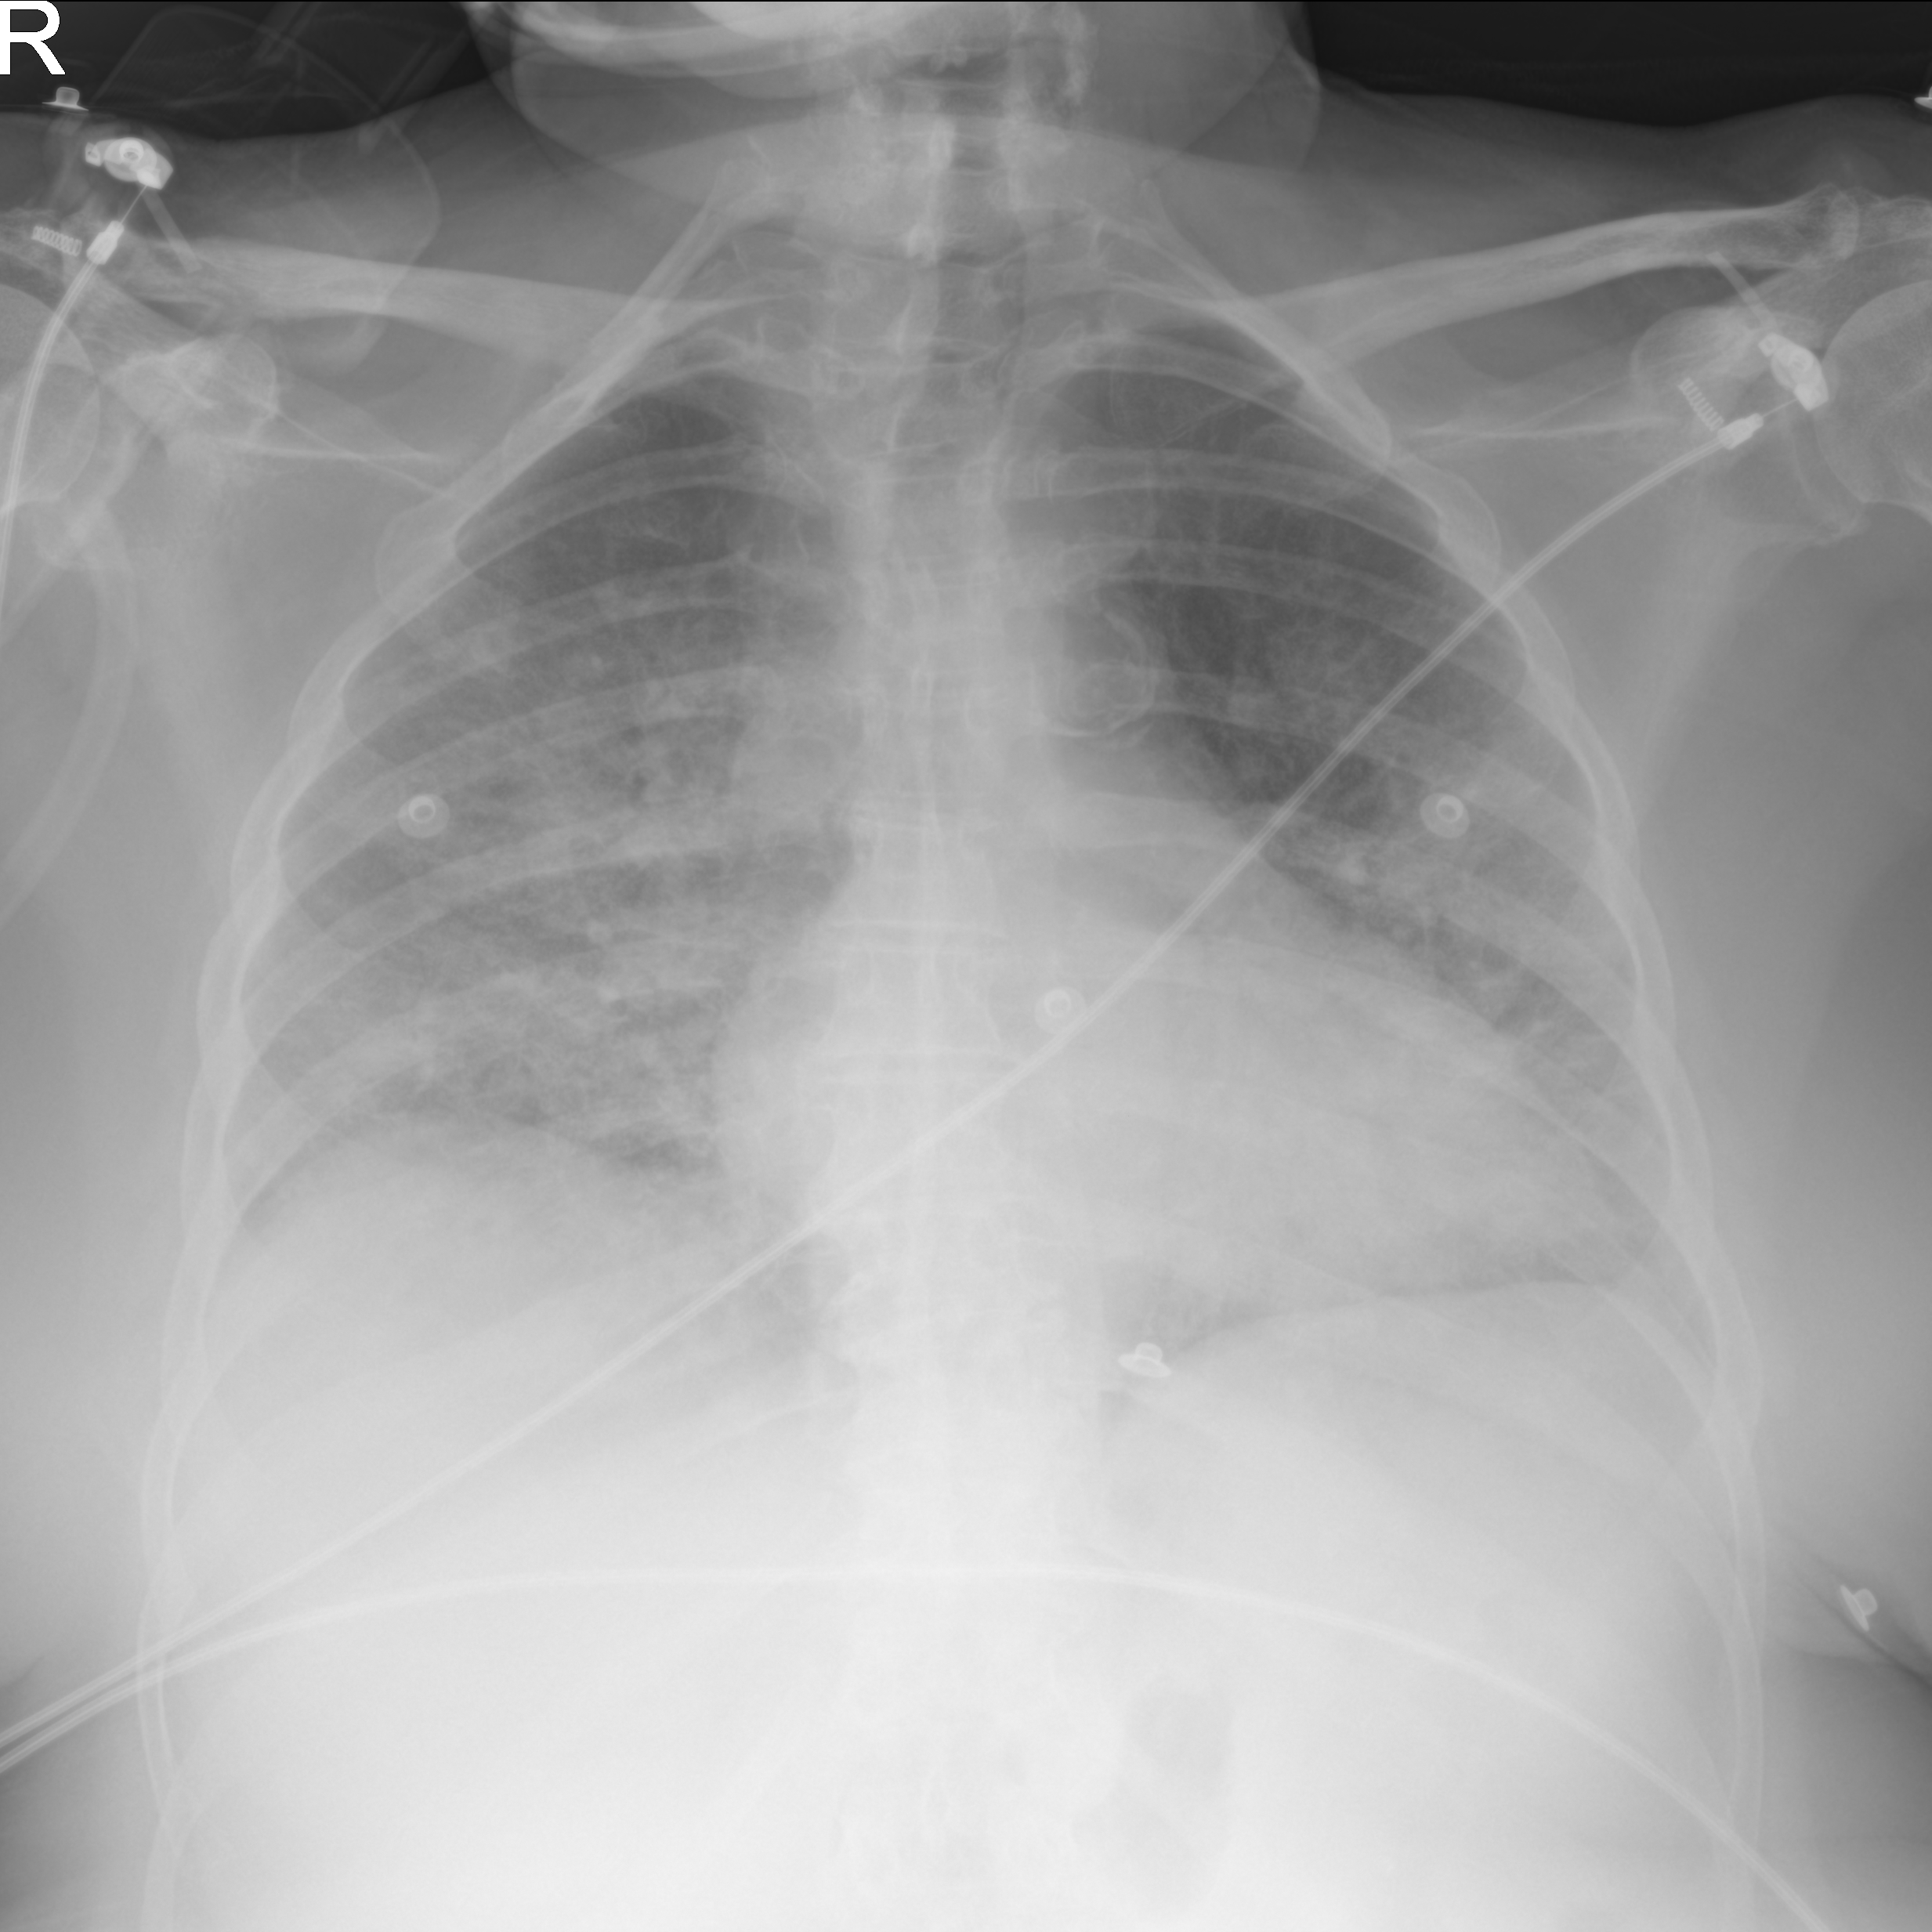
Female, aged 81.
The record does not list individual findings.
Radiograph of the thorax, anteroposterior (AP) projection.
LABORATORY (SARS-CoV-2, nasopharyngeal swab):
Positive (virus detected).